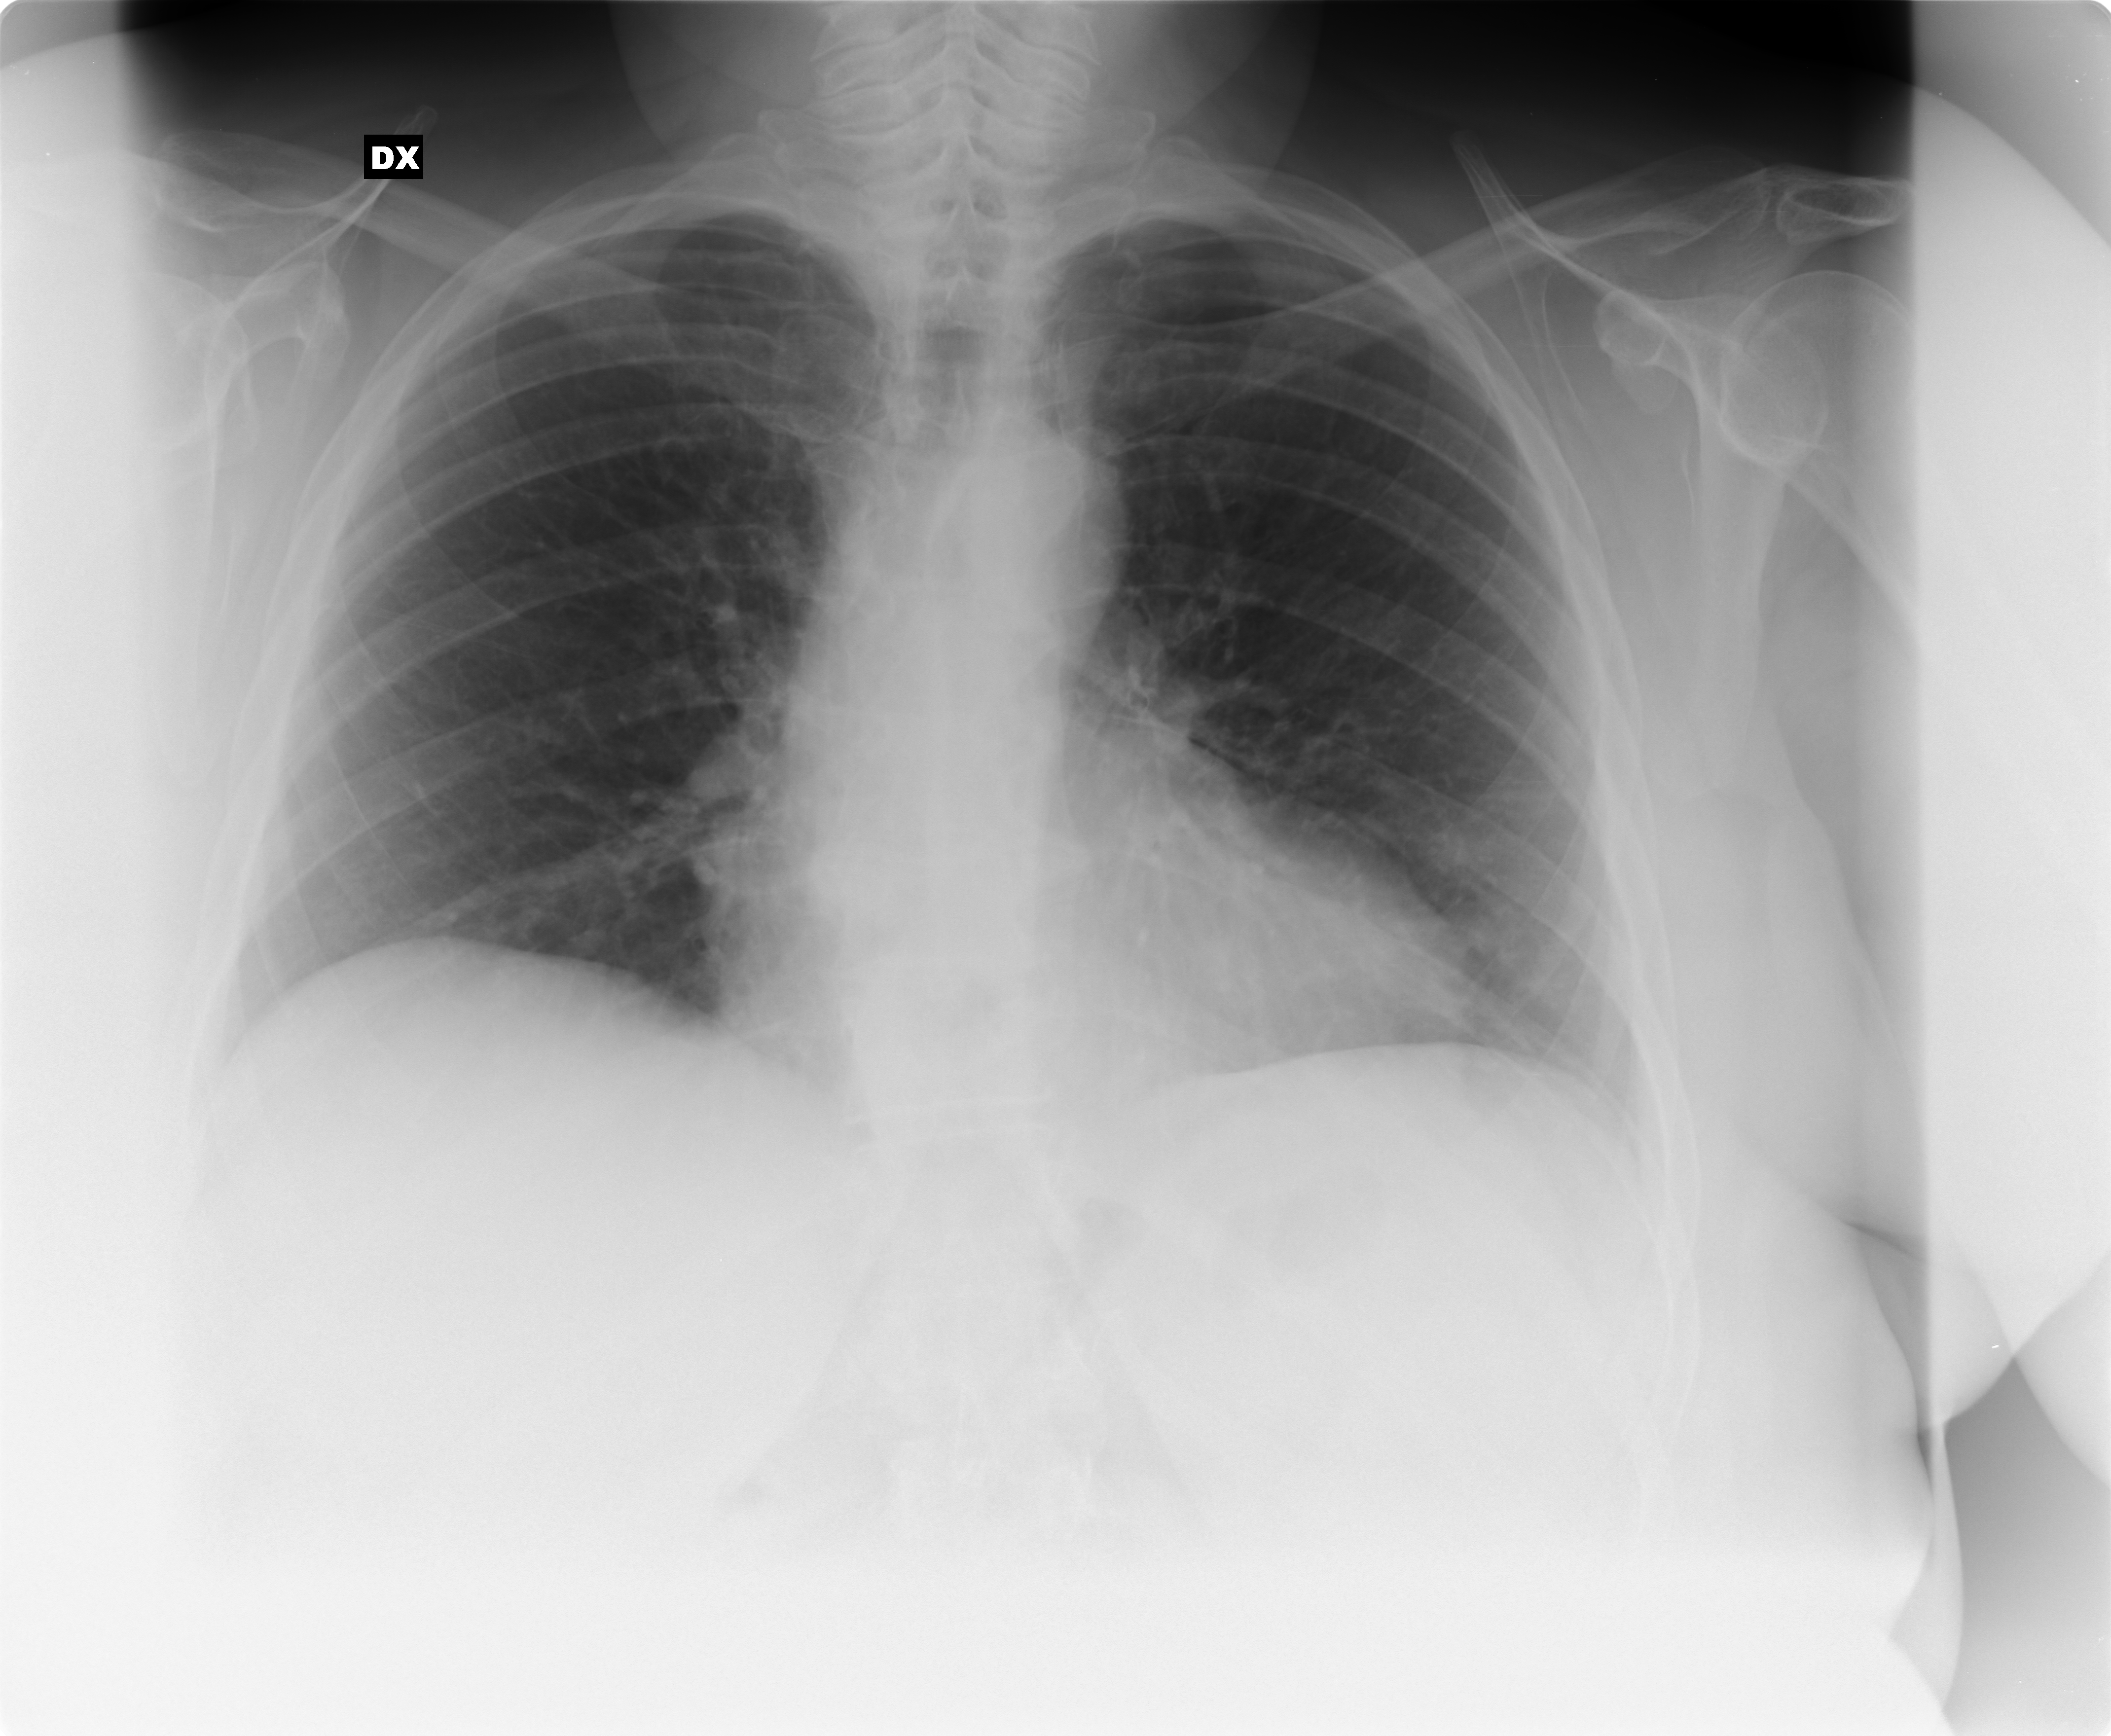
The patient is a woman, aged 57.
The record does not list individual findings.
This is a radiograph of the chest.
The nasopharyngeal swab was positive for SARS-CoV-2.
Radiologists recorded no apparent lung abnormality.